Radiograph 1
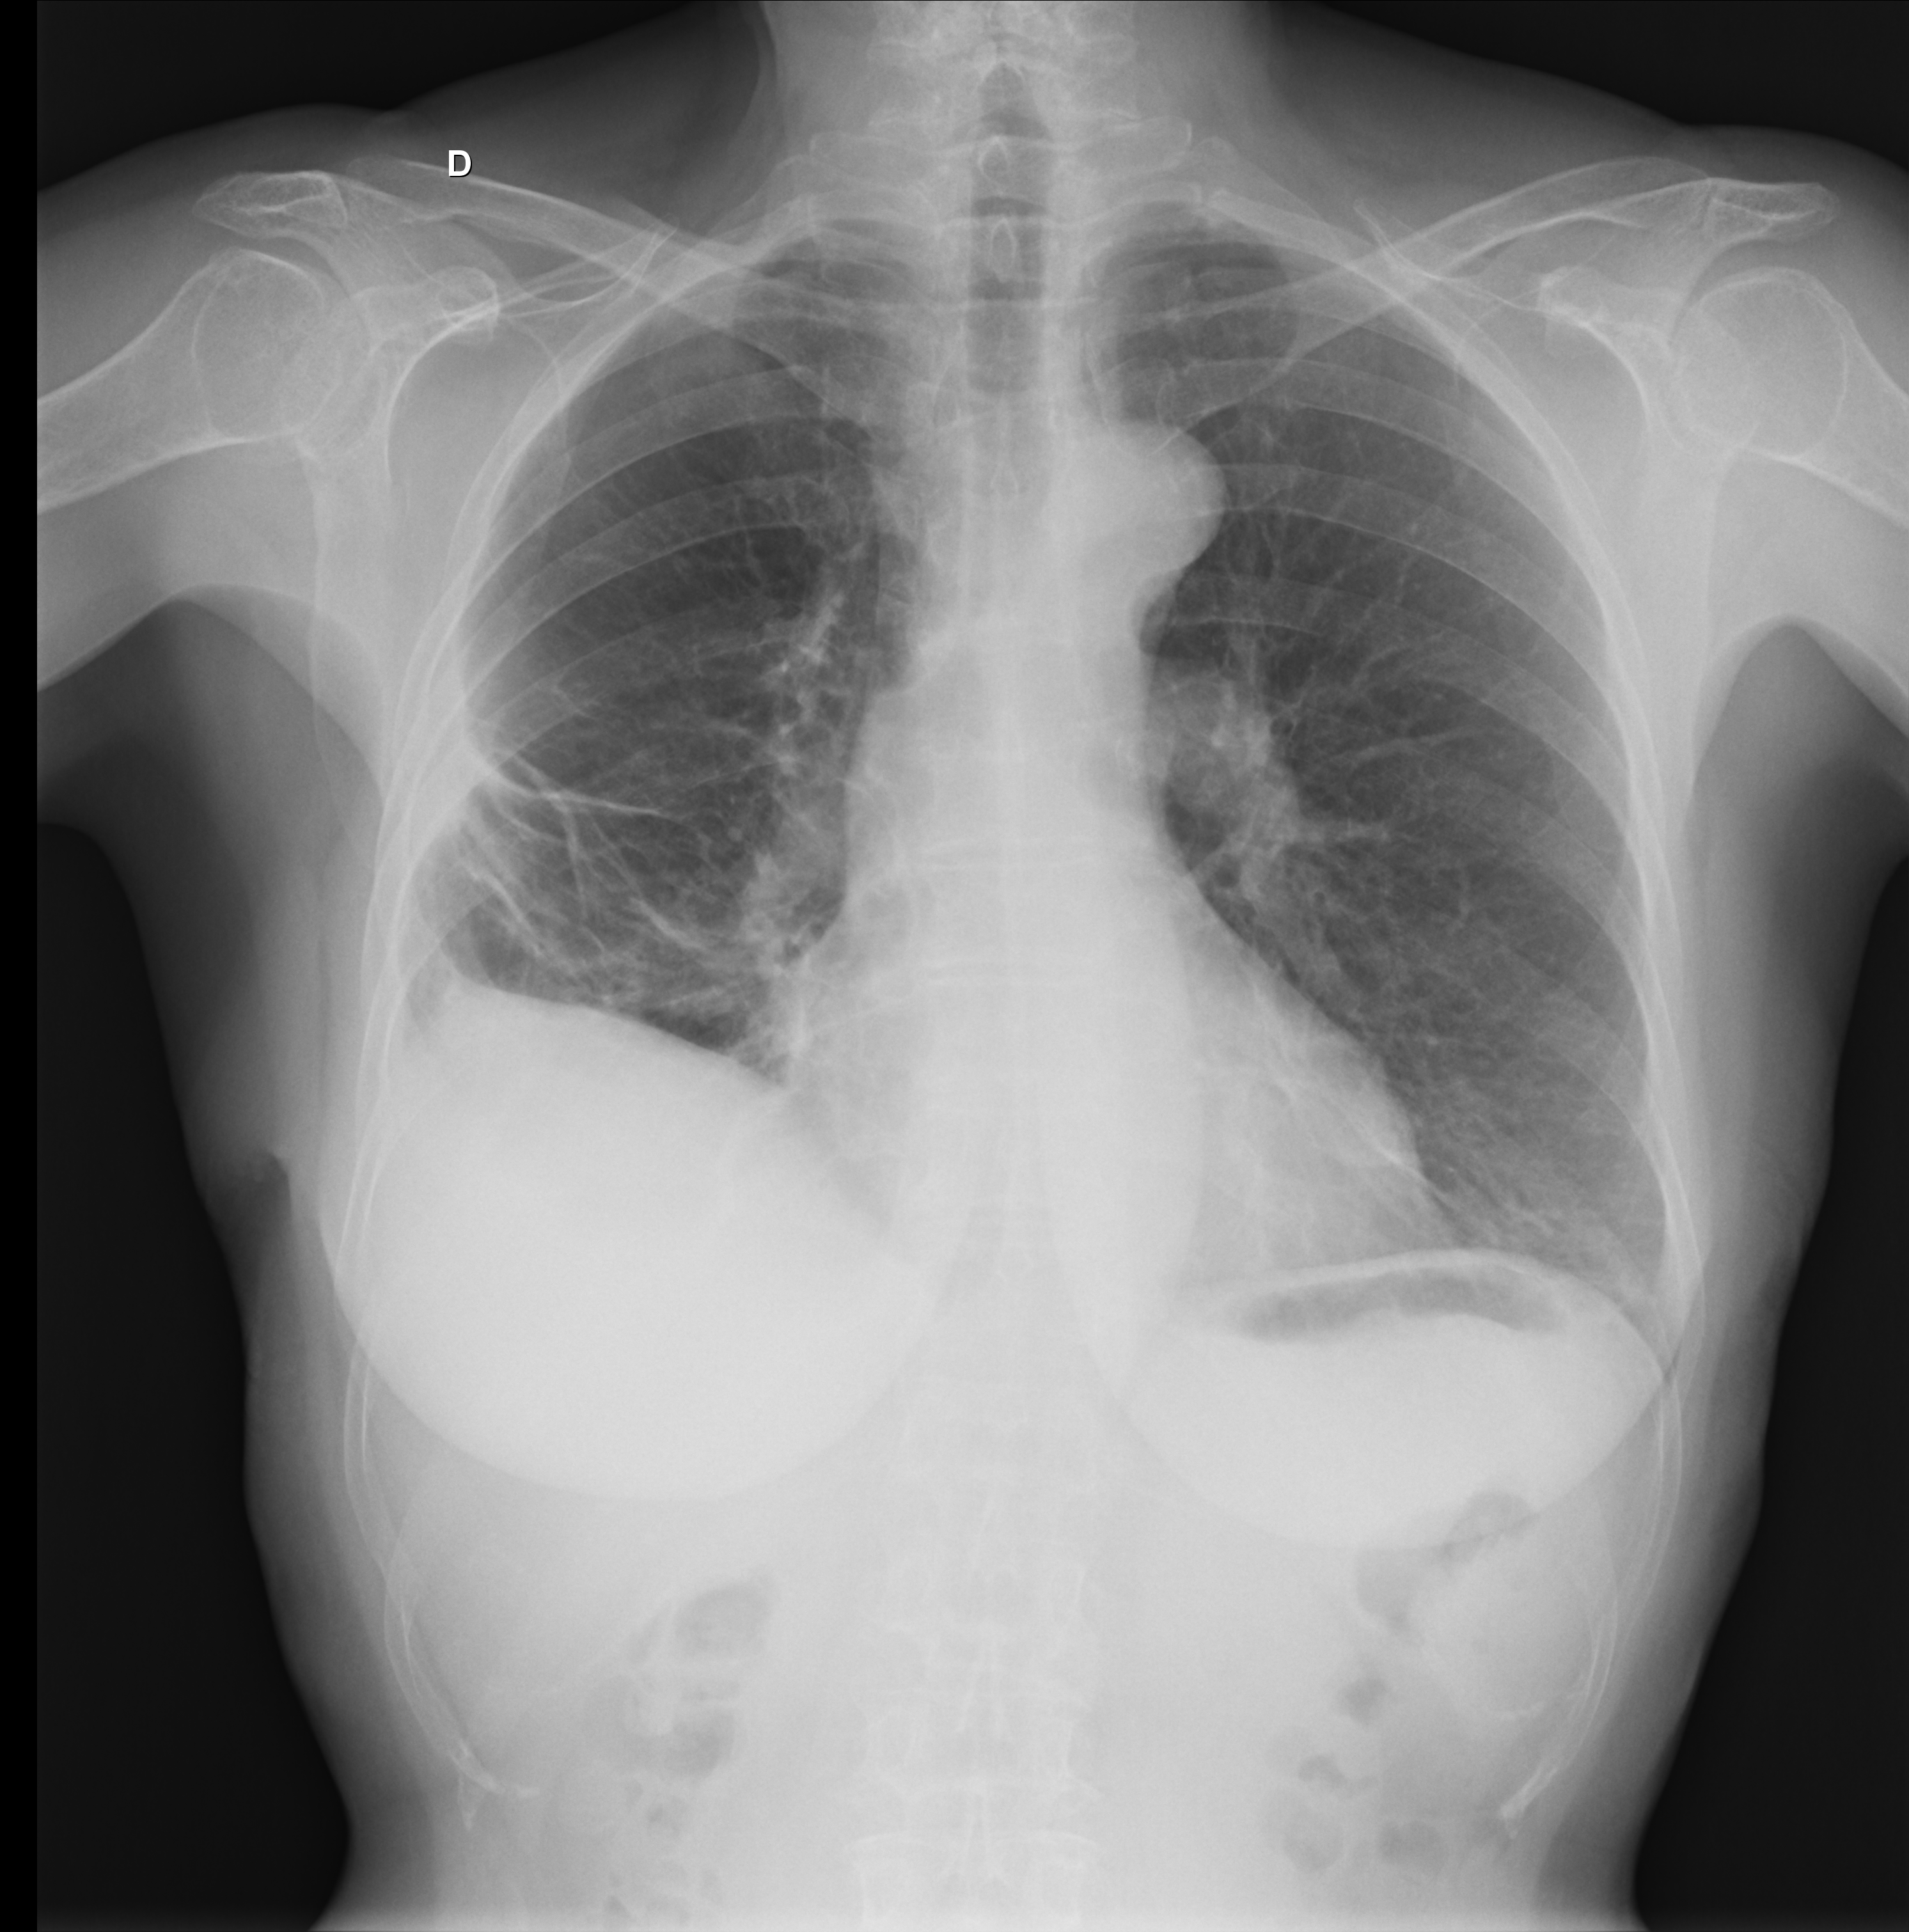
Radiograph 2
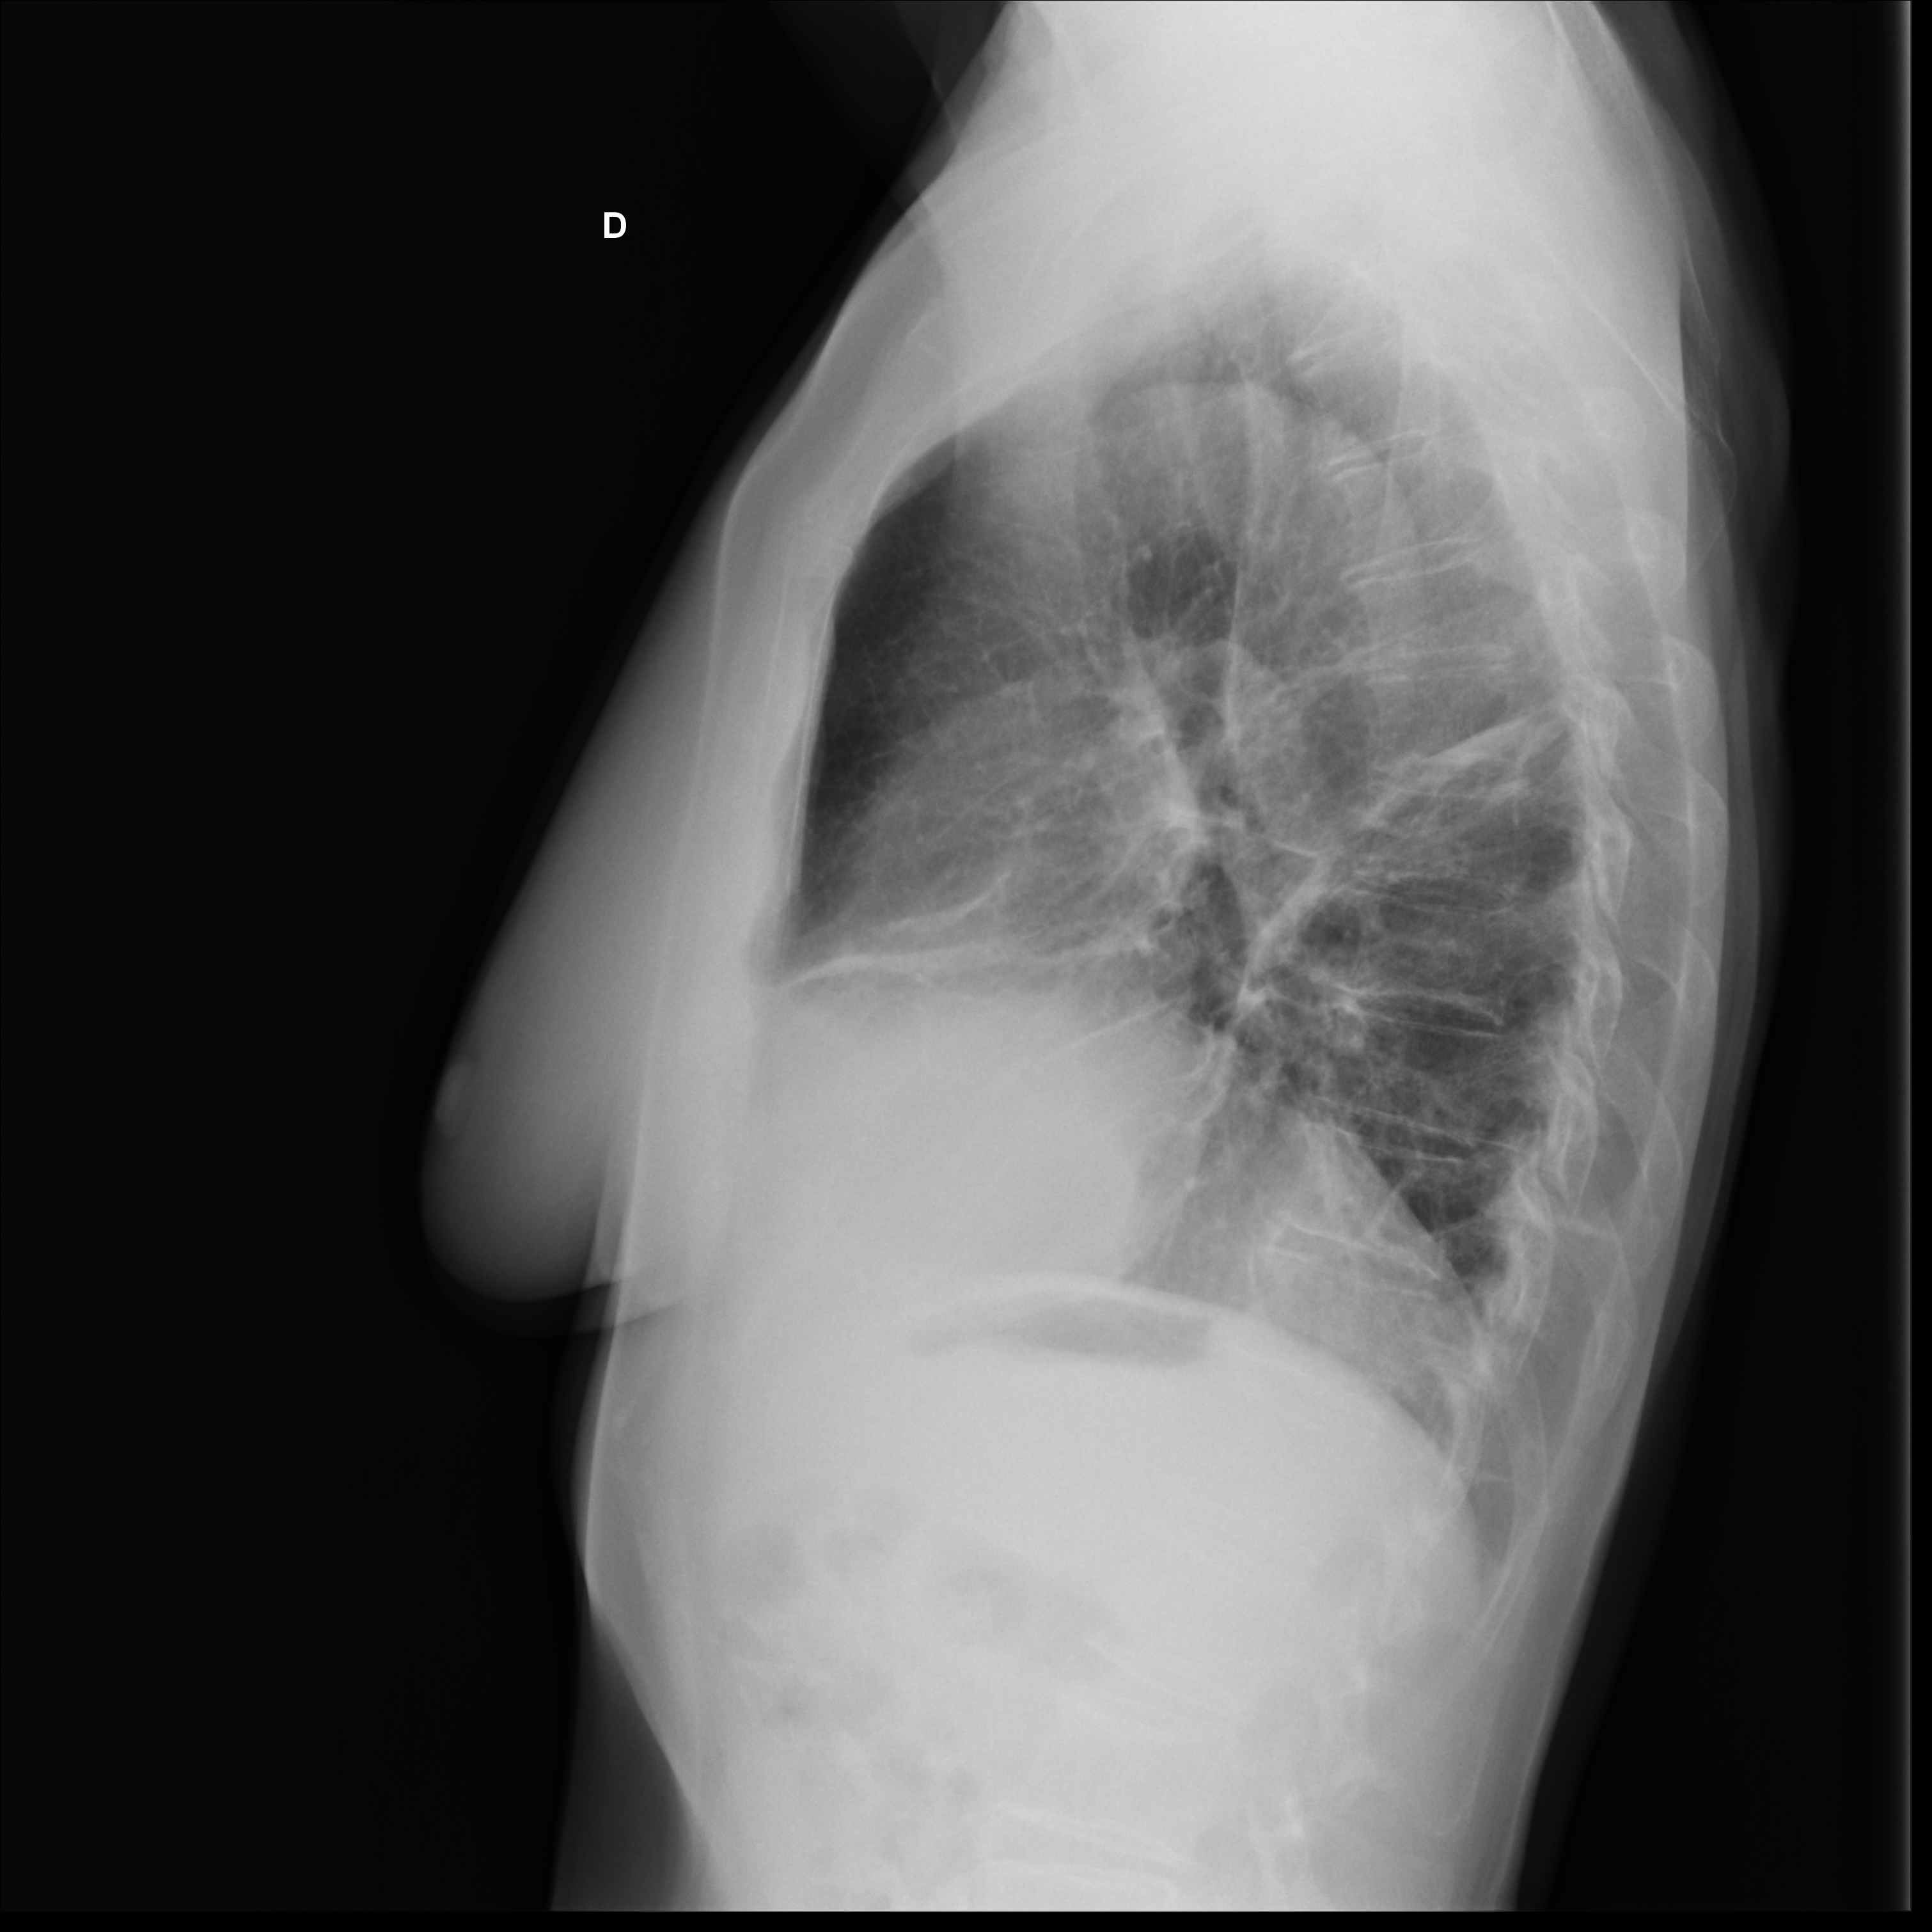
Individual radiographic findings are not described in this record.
{
  "exam": "CXR",
  "projection": "PA (Radiograph 1), lateral (Radiograph 2)",
  "covid19_swab": "negative",
  "recorded_assessment": "abnormal (finding recorded)"
}